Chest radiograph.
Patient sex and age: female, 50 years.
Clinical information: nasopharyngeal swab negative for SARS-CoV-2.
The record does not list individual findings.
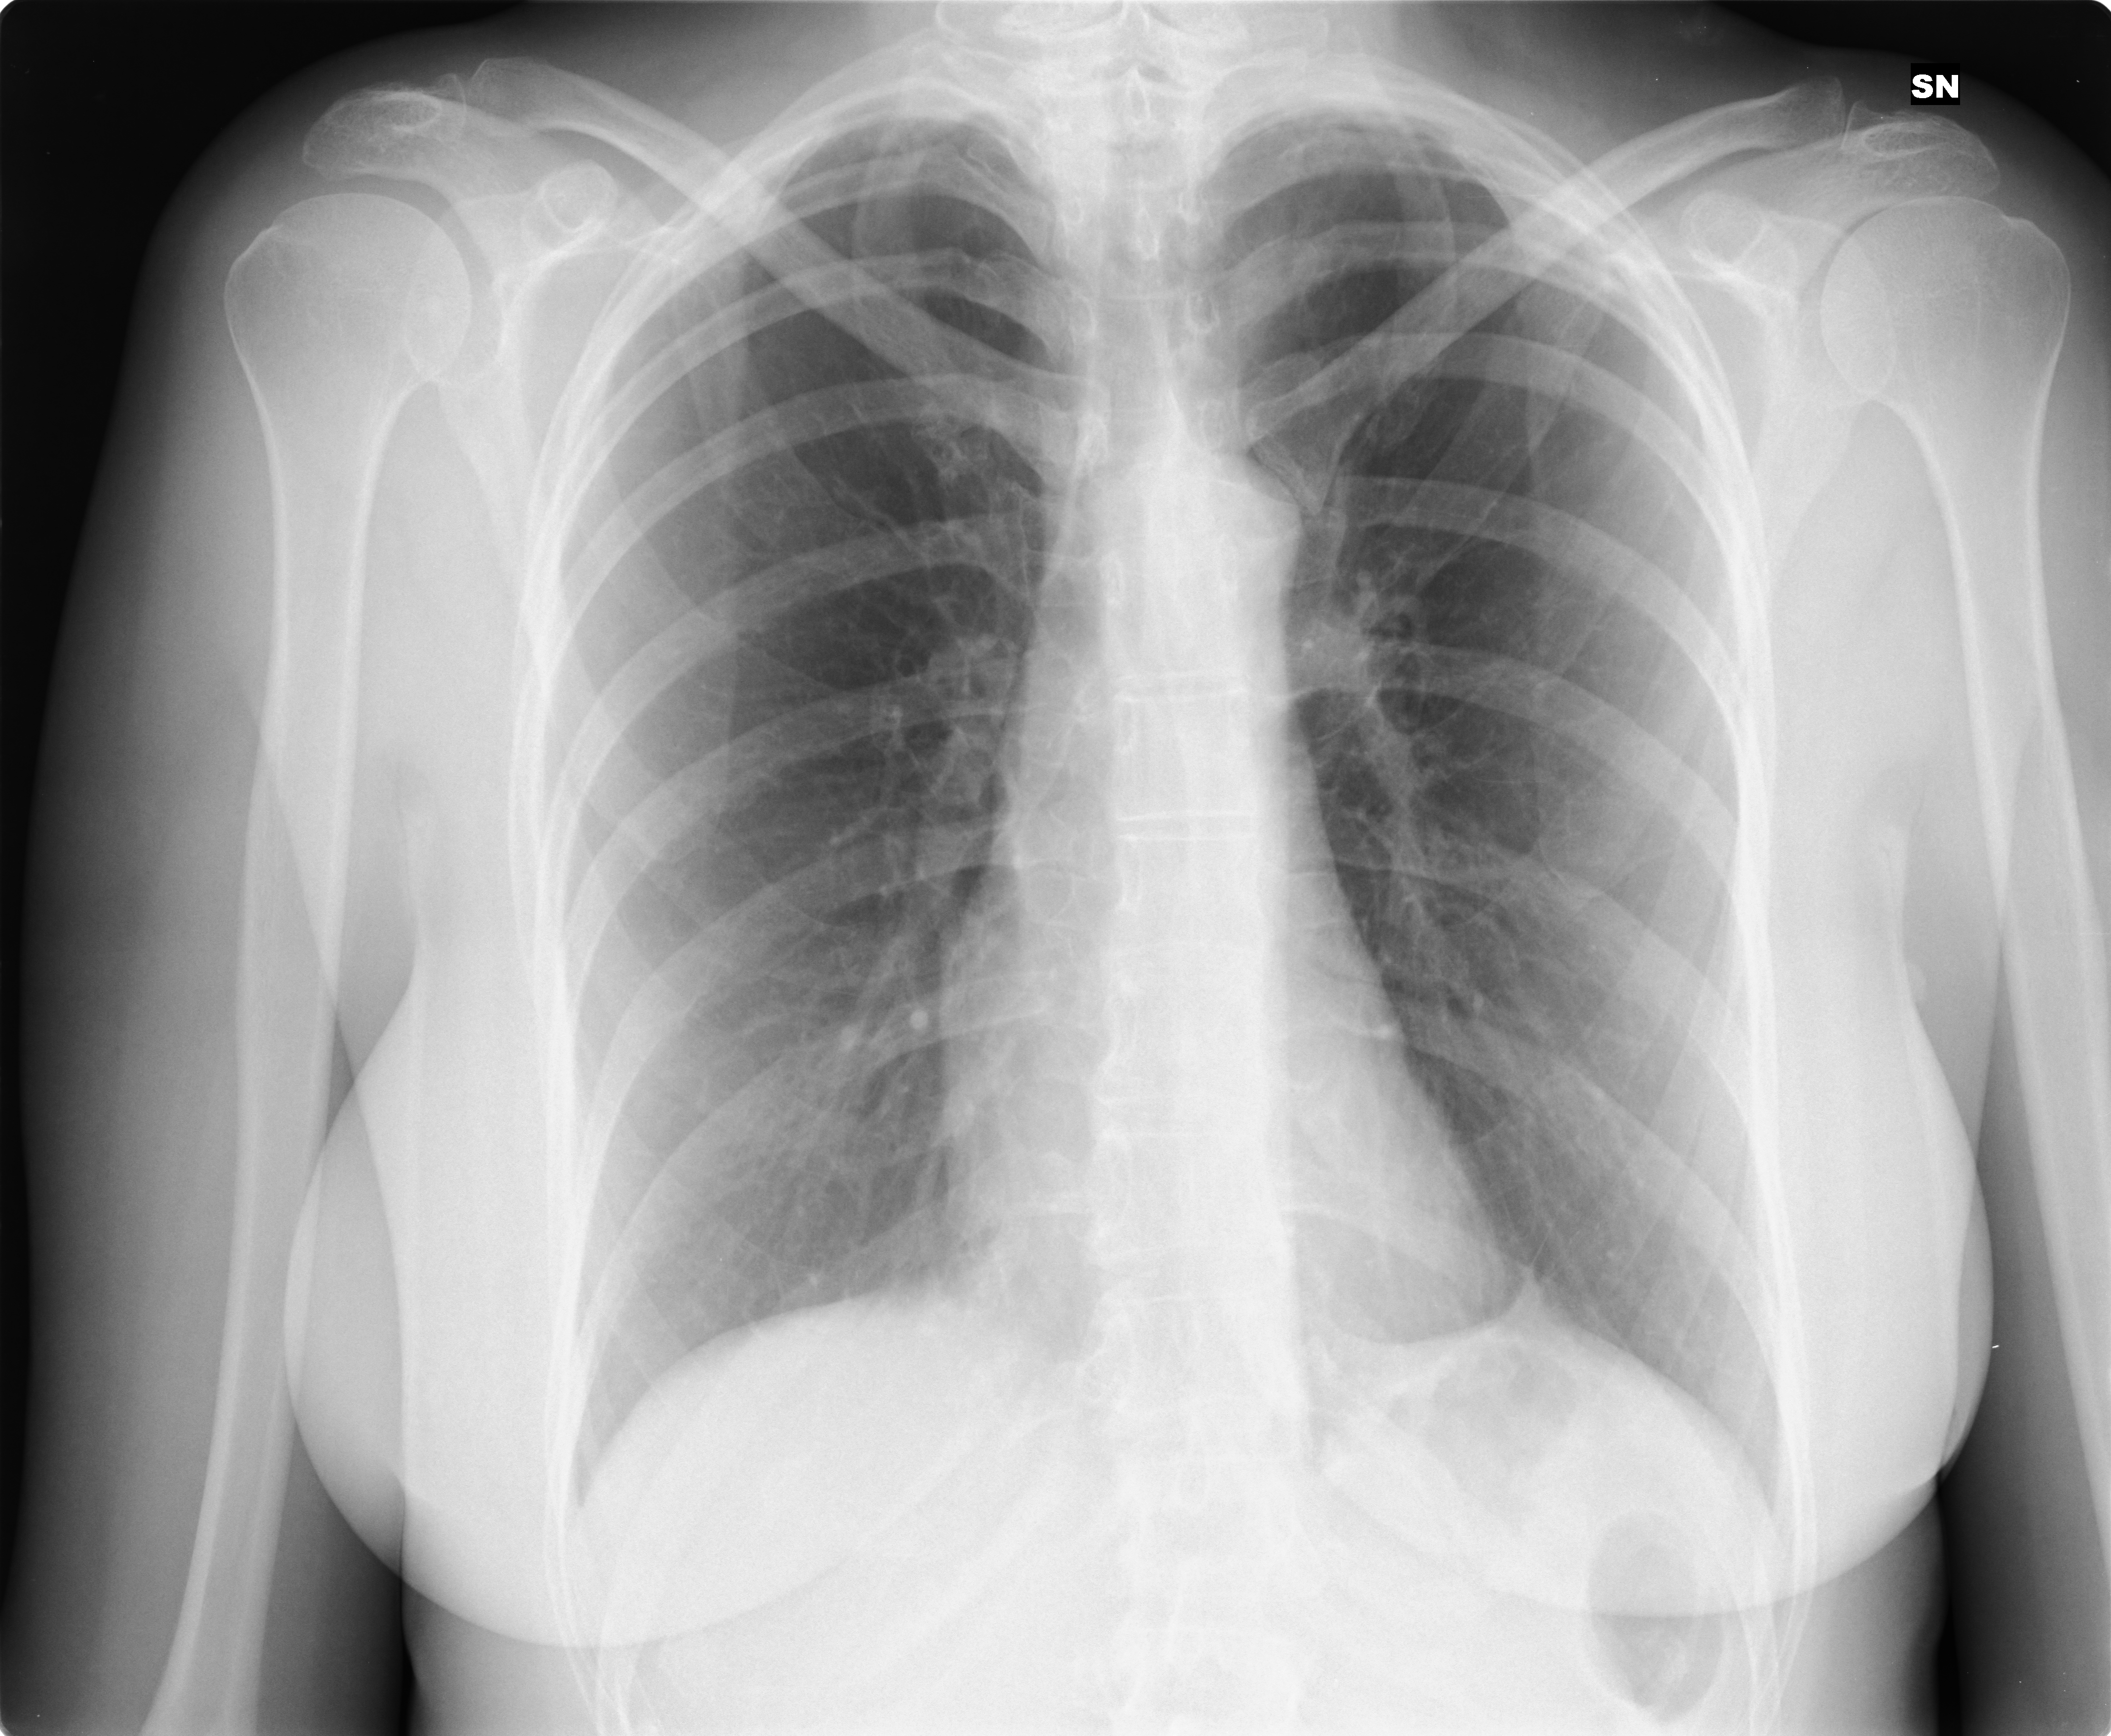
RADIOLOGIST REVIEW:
No apparent lung finding recorded.